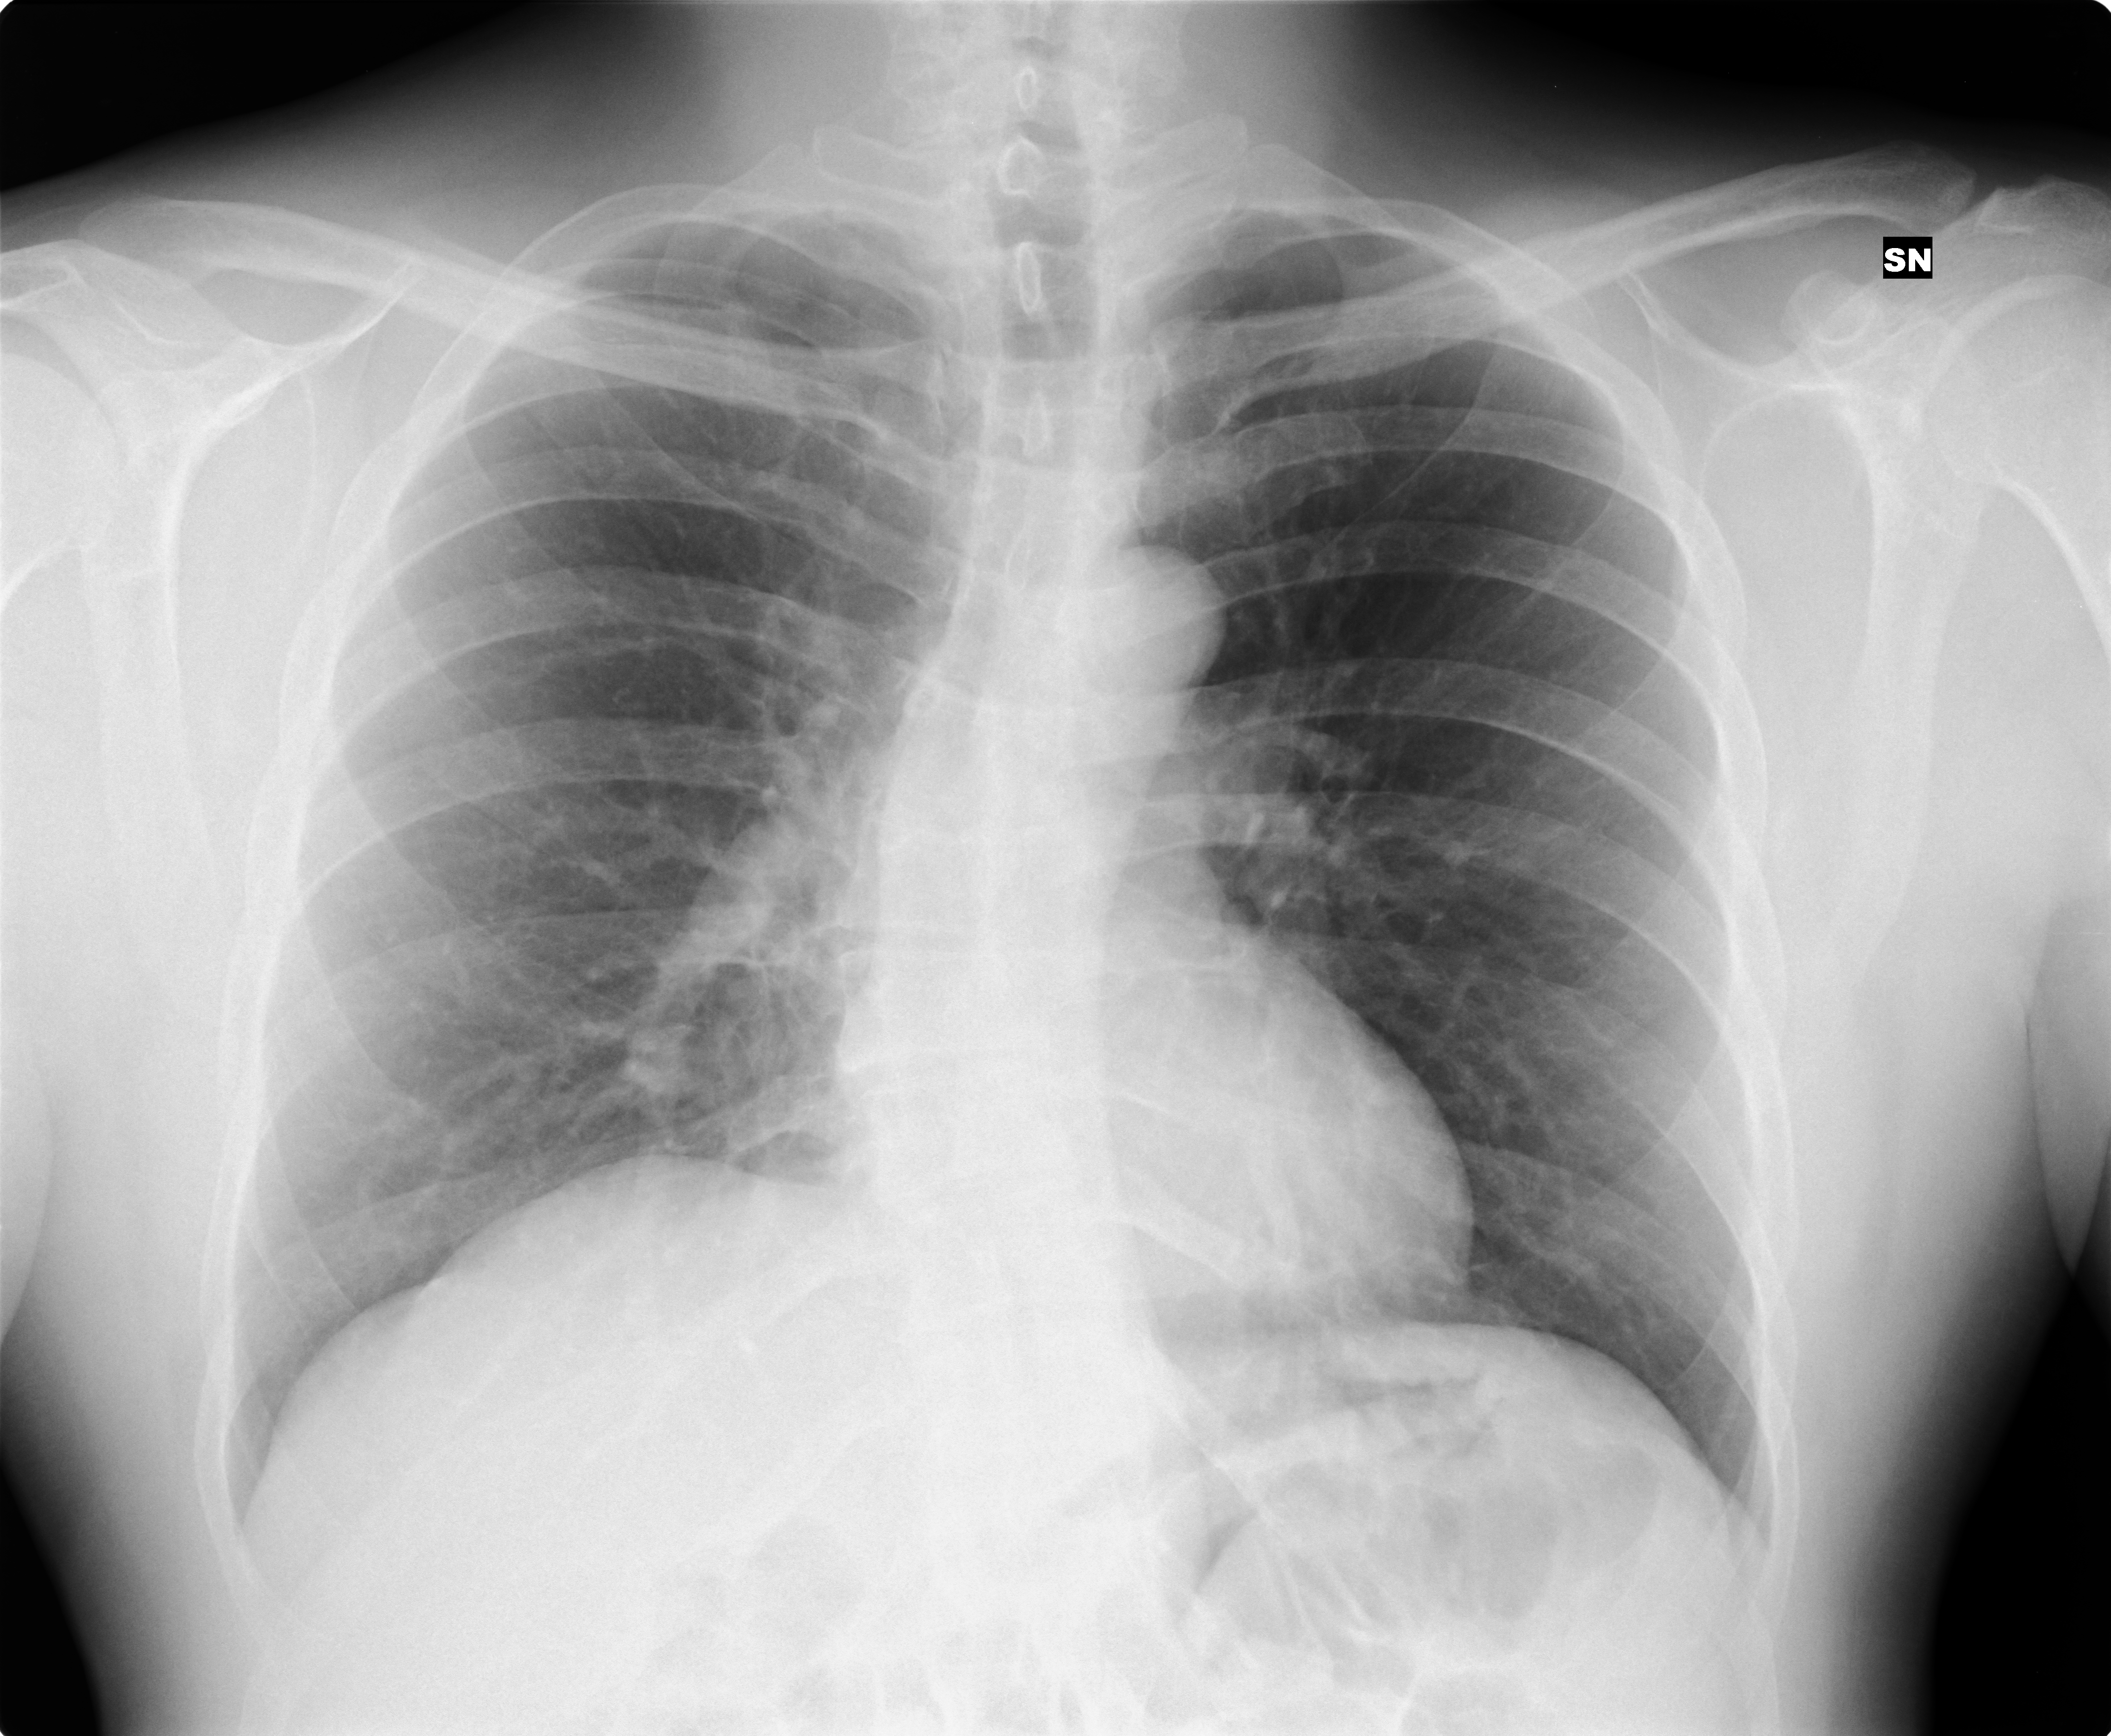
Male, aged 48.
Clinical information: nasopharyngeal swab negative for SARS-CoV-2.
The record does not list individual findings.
Chest X-ray.
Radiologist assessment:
No apparent lung abnormality.